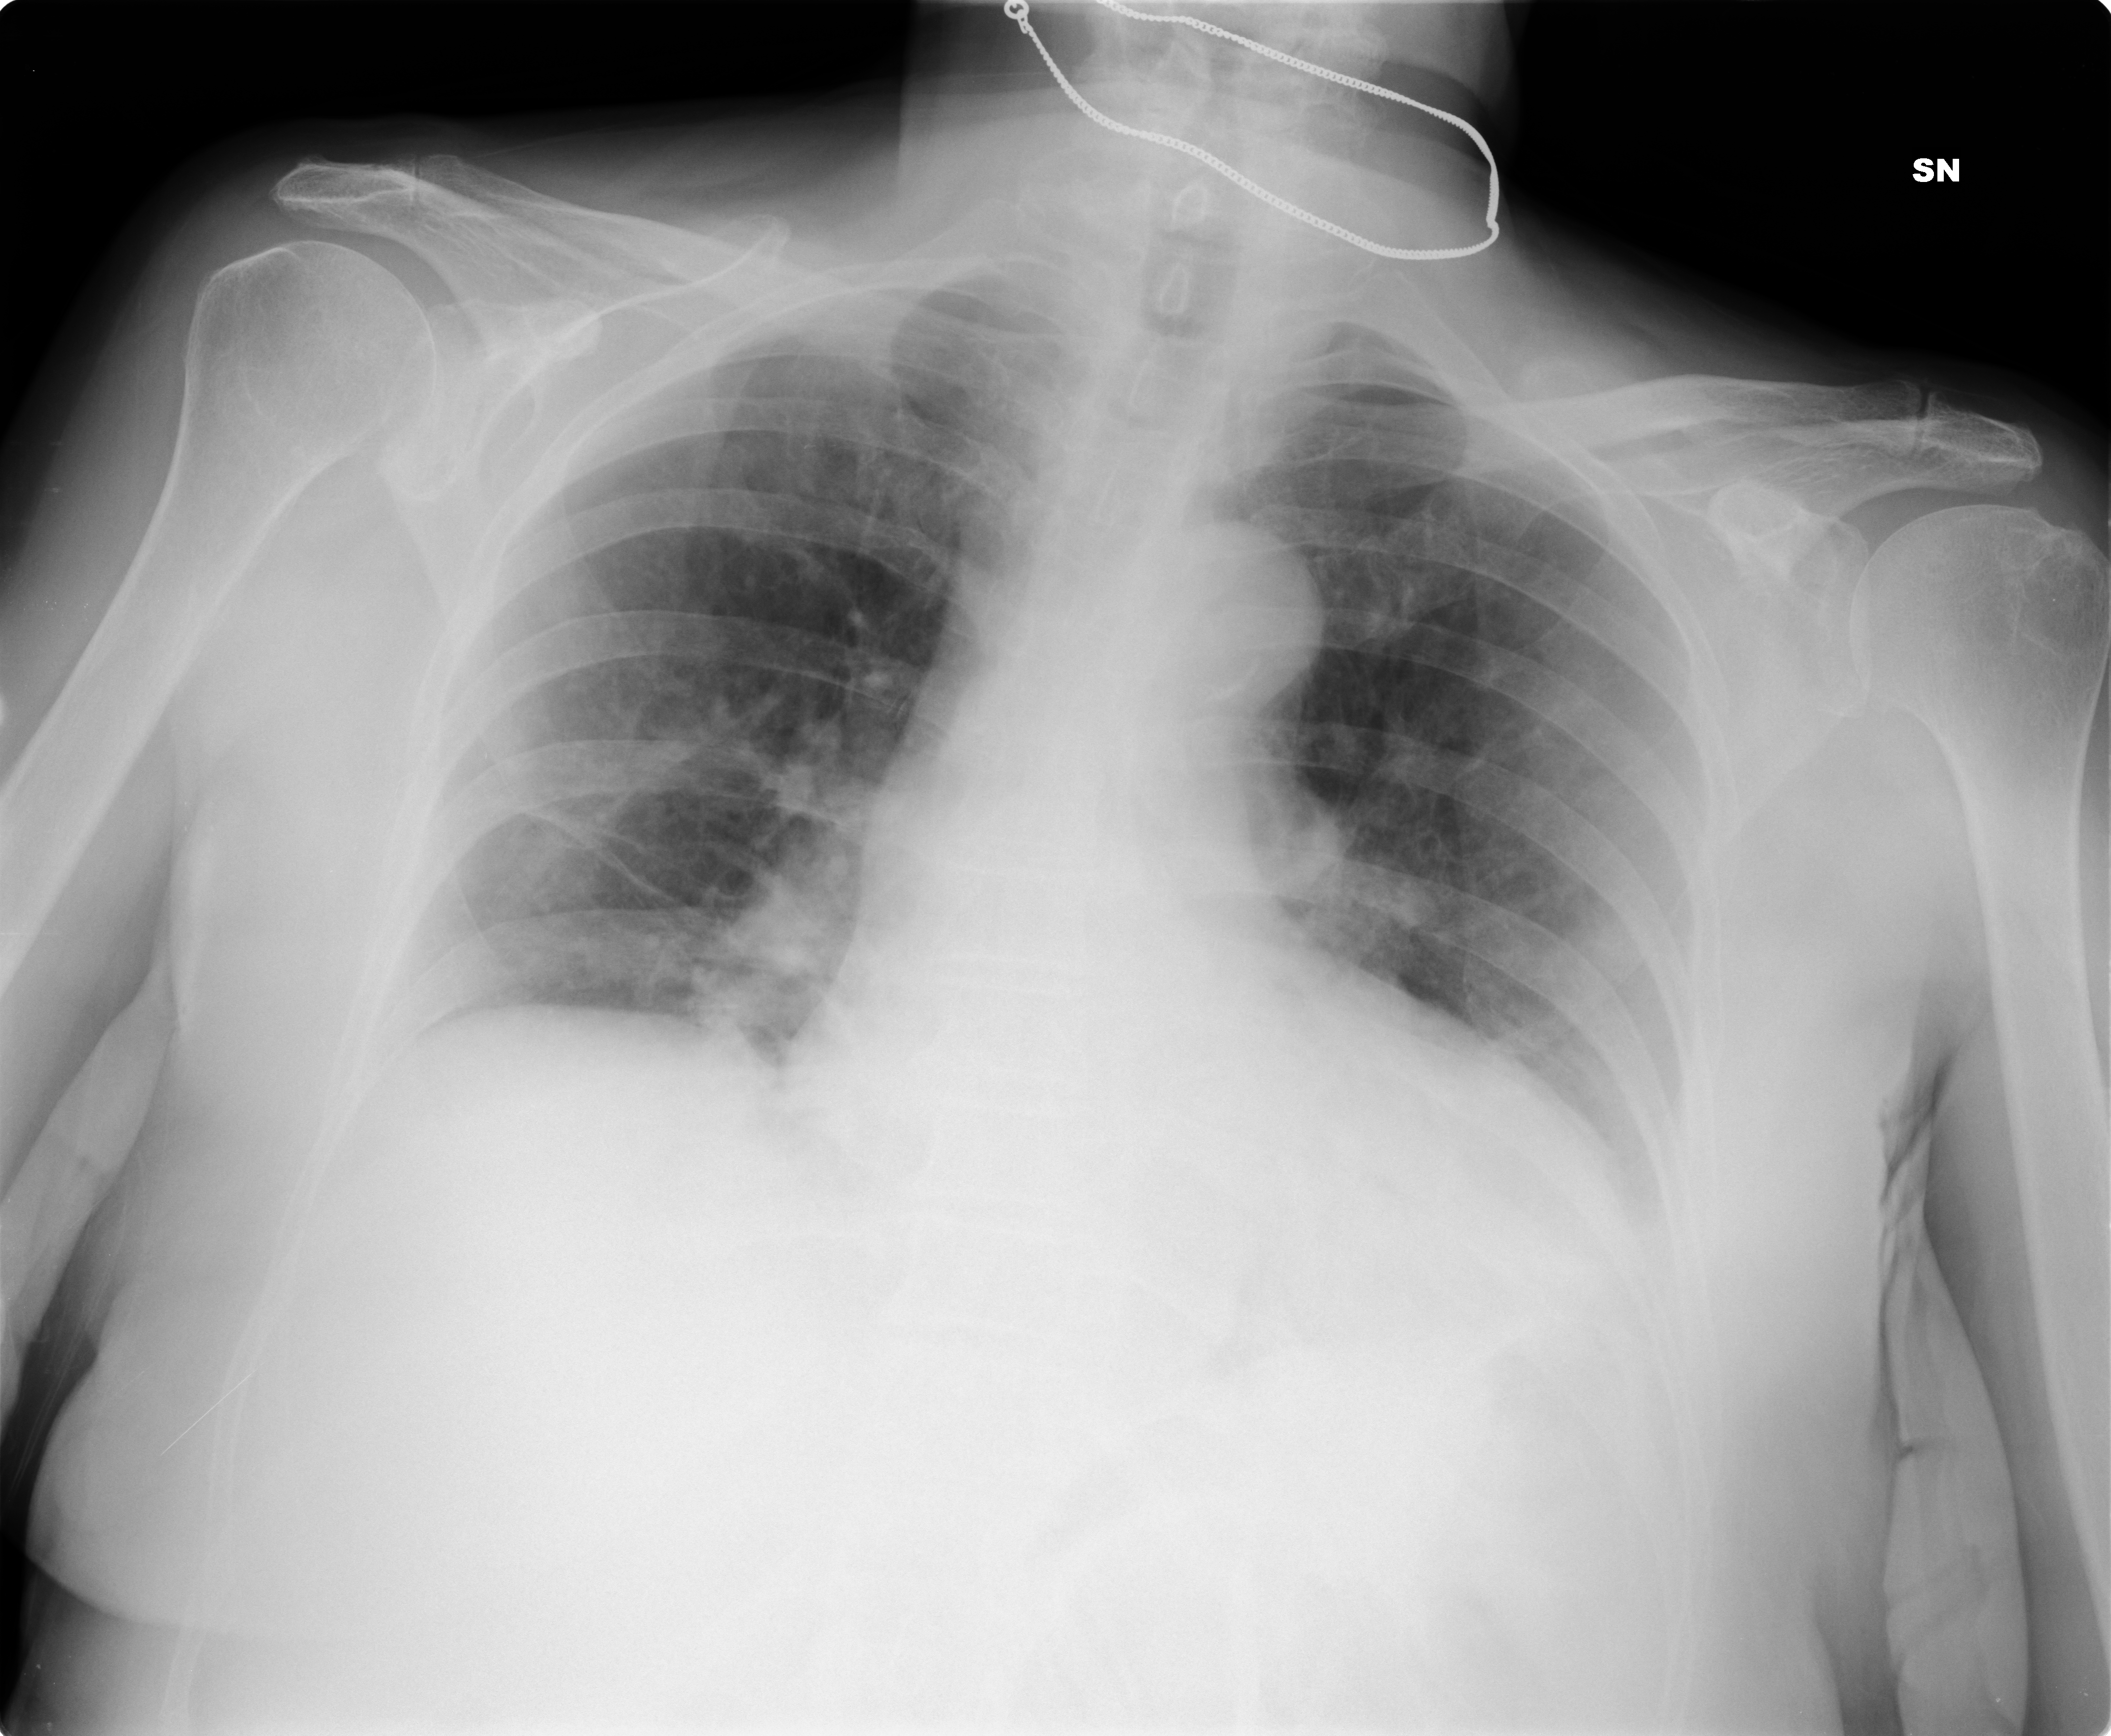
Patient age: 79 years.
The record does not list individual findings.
{
  "exam": "chest radiograph",
  "sex": "female",
  "covid19_swab": "positive (virus detected)",
  "radiologist_review": "abnormal (finding recorded)"
}